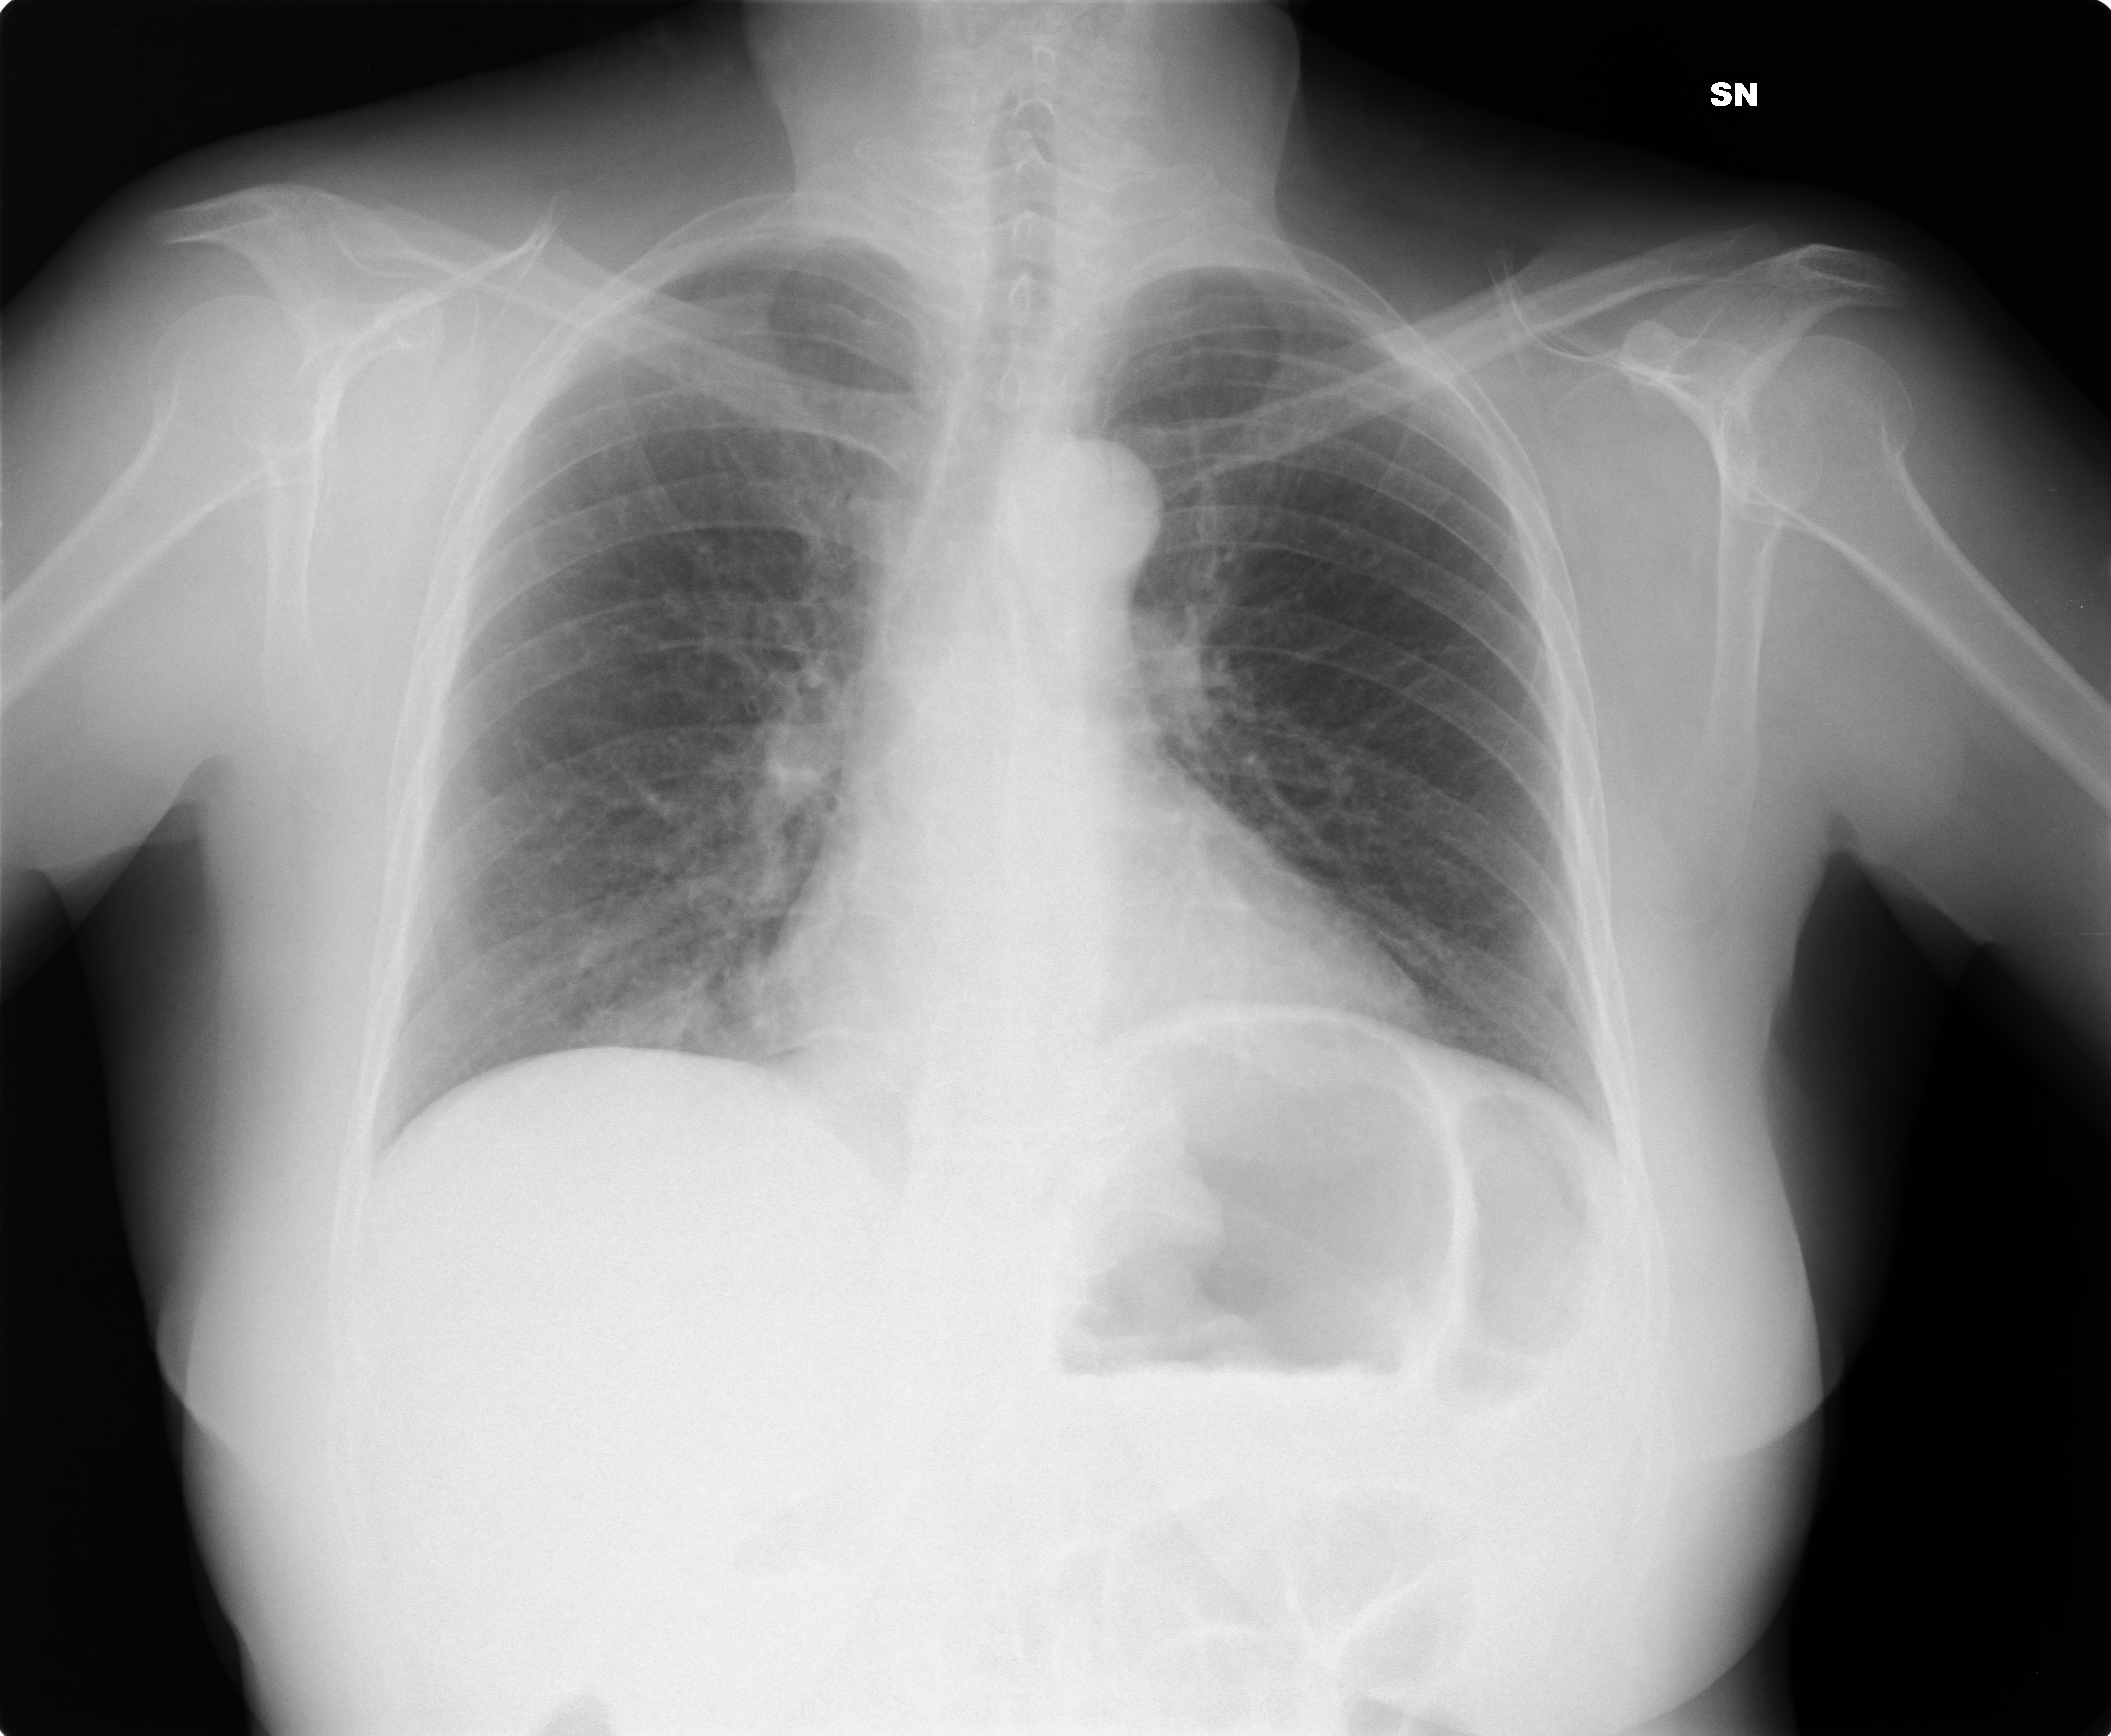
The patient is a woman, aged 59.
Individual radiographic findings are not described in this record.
Examination: chest radiograph.
On radiologist review, at least one radiological finding was present.
A nasopharyngeal swab confirmed SARS-CoV-2 infection in this patient.